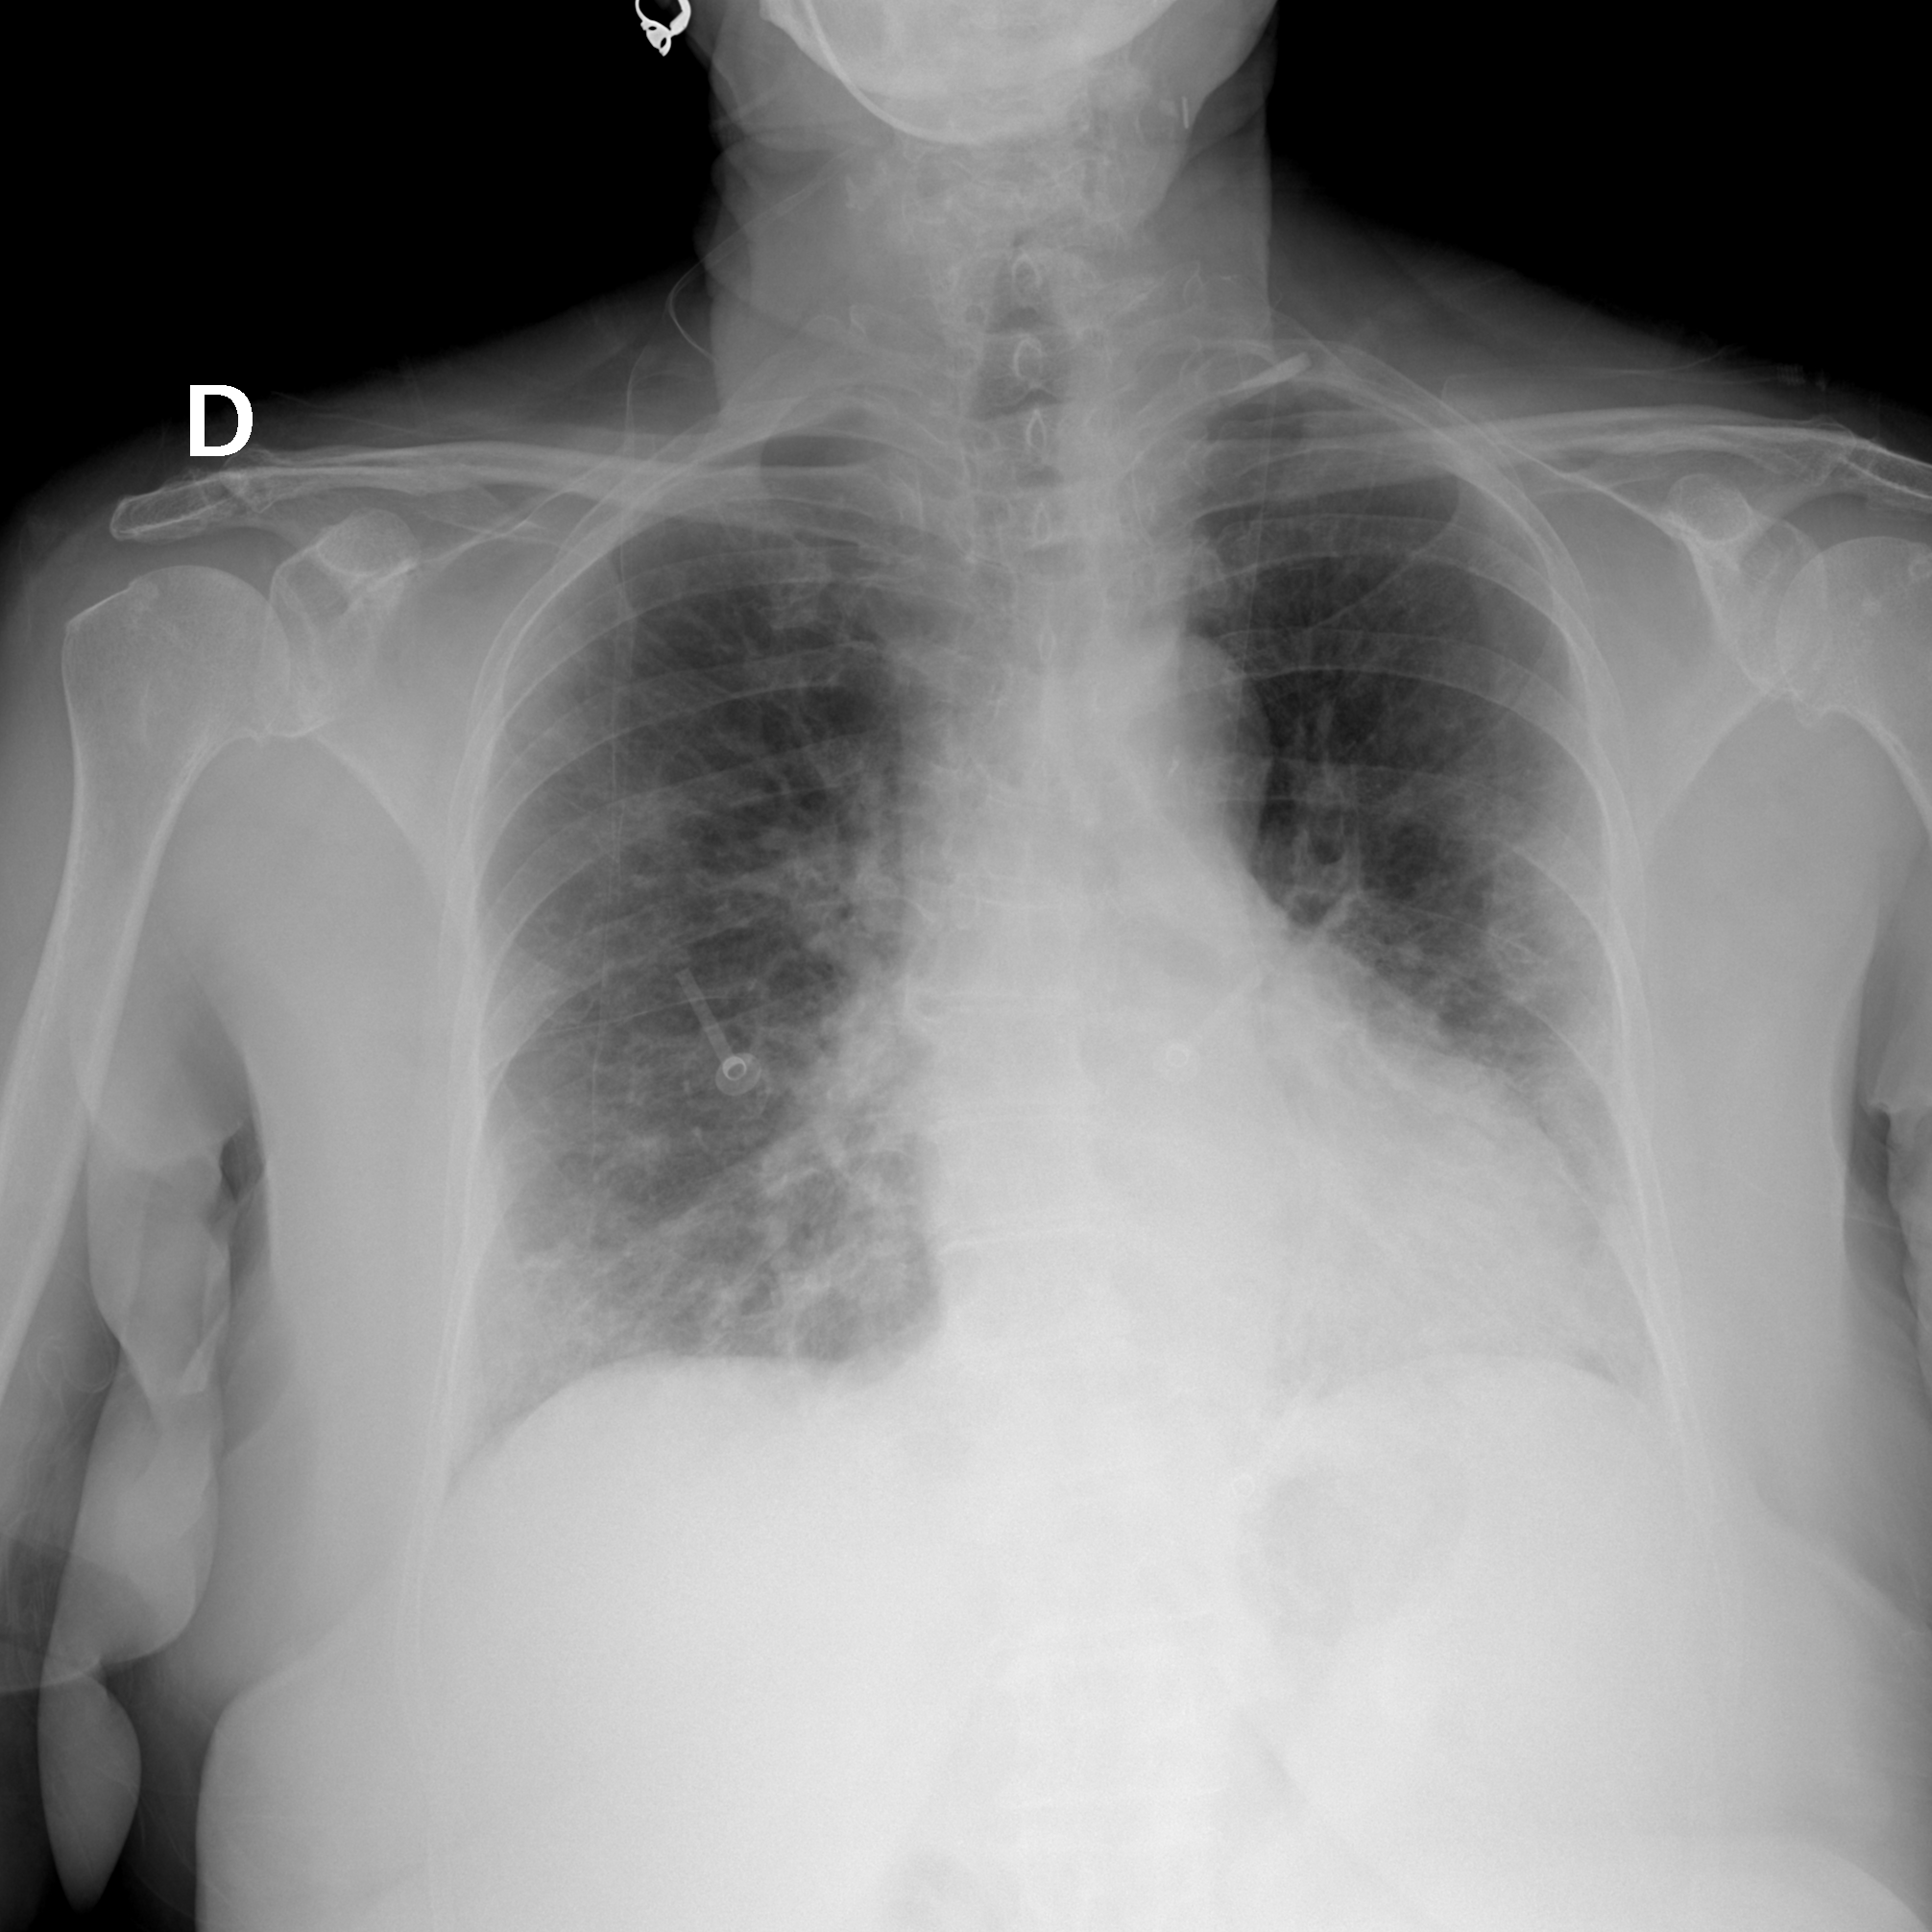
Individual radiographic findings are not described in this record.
{
  "study": "chest X-ray",
  "view": "anteroposterior (AP)",
  "sars_cov_2_swab": "positive (virus detected)"
}